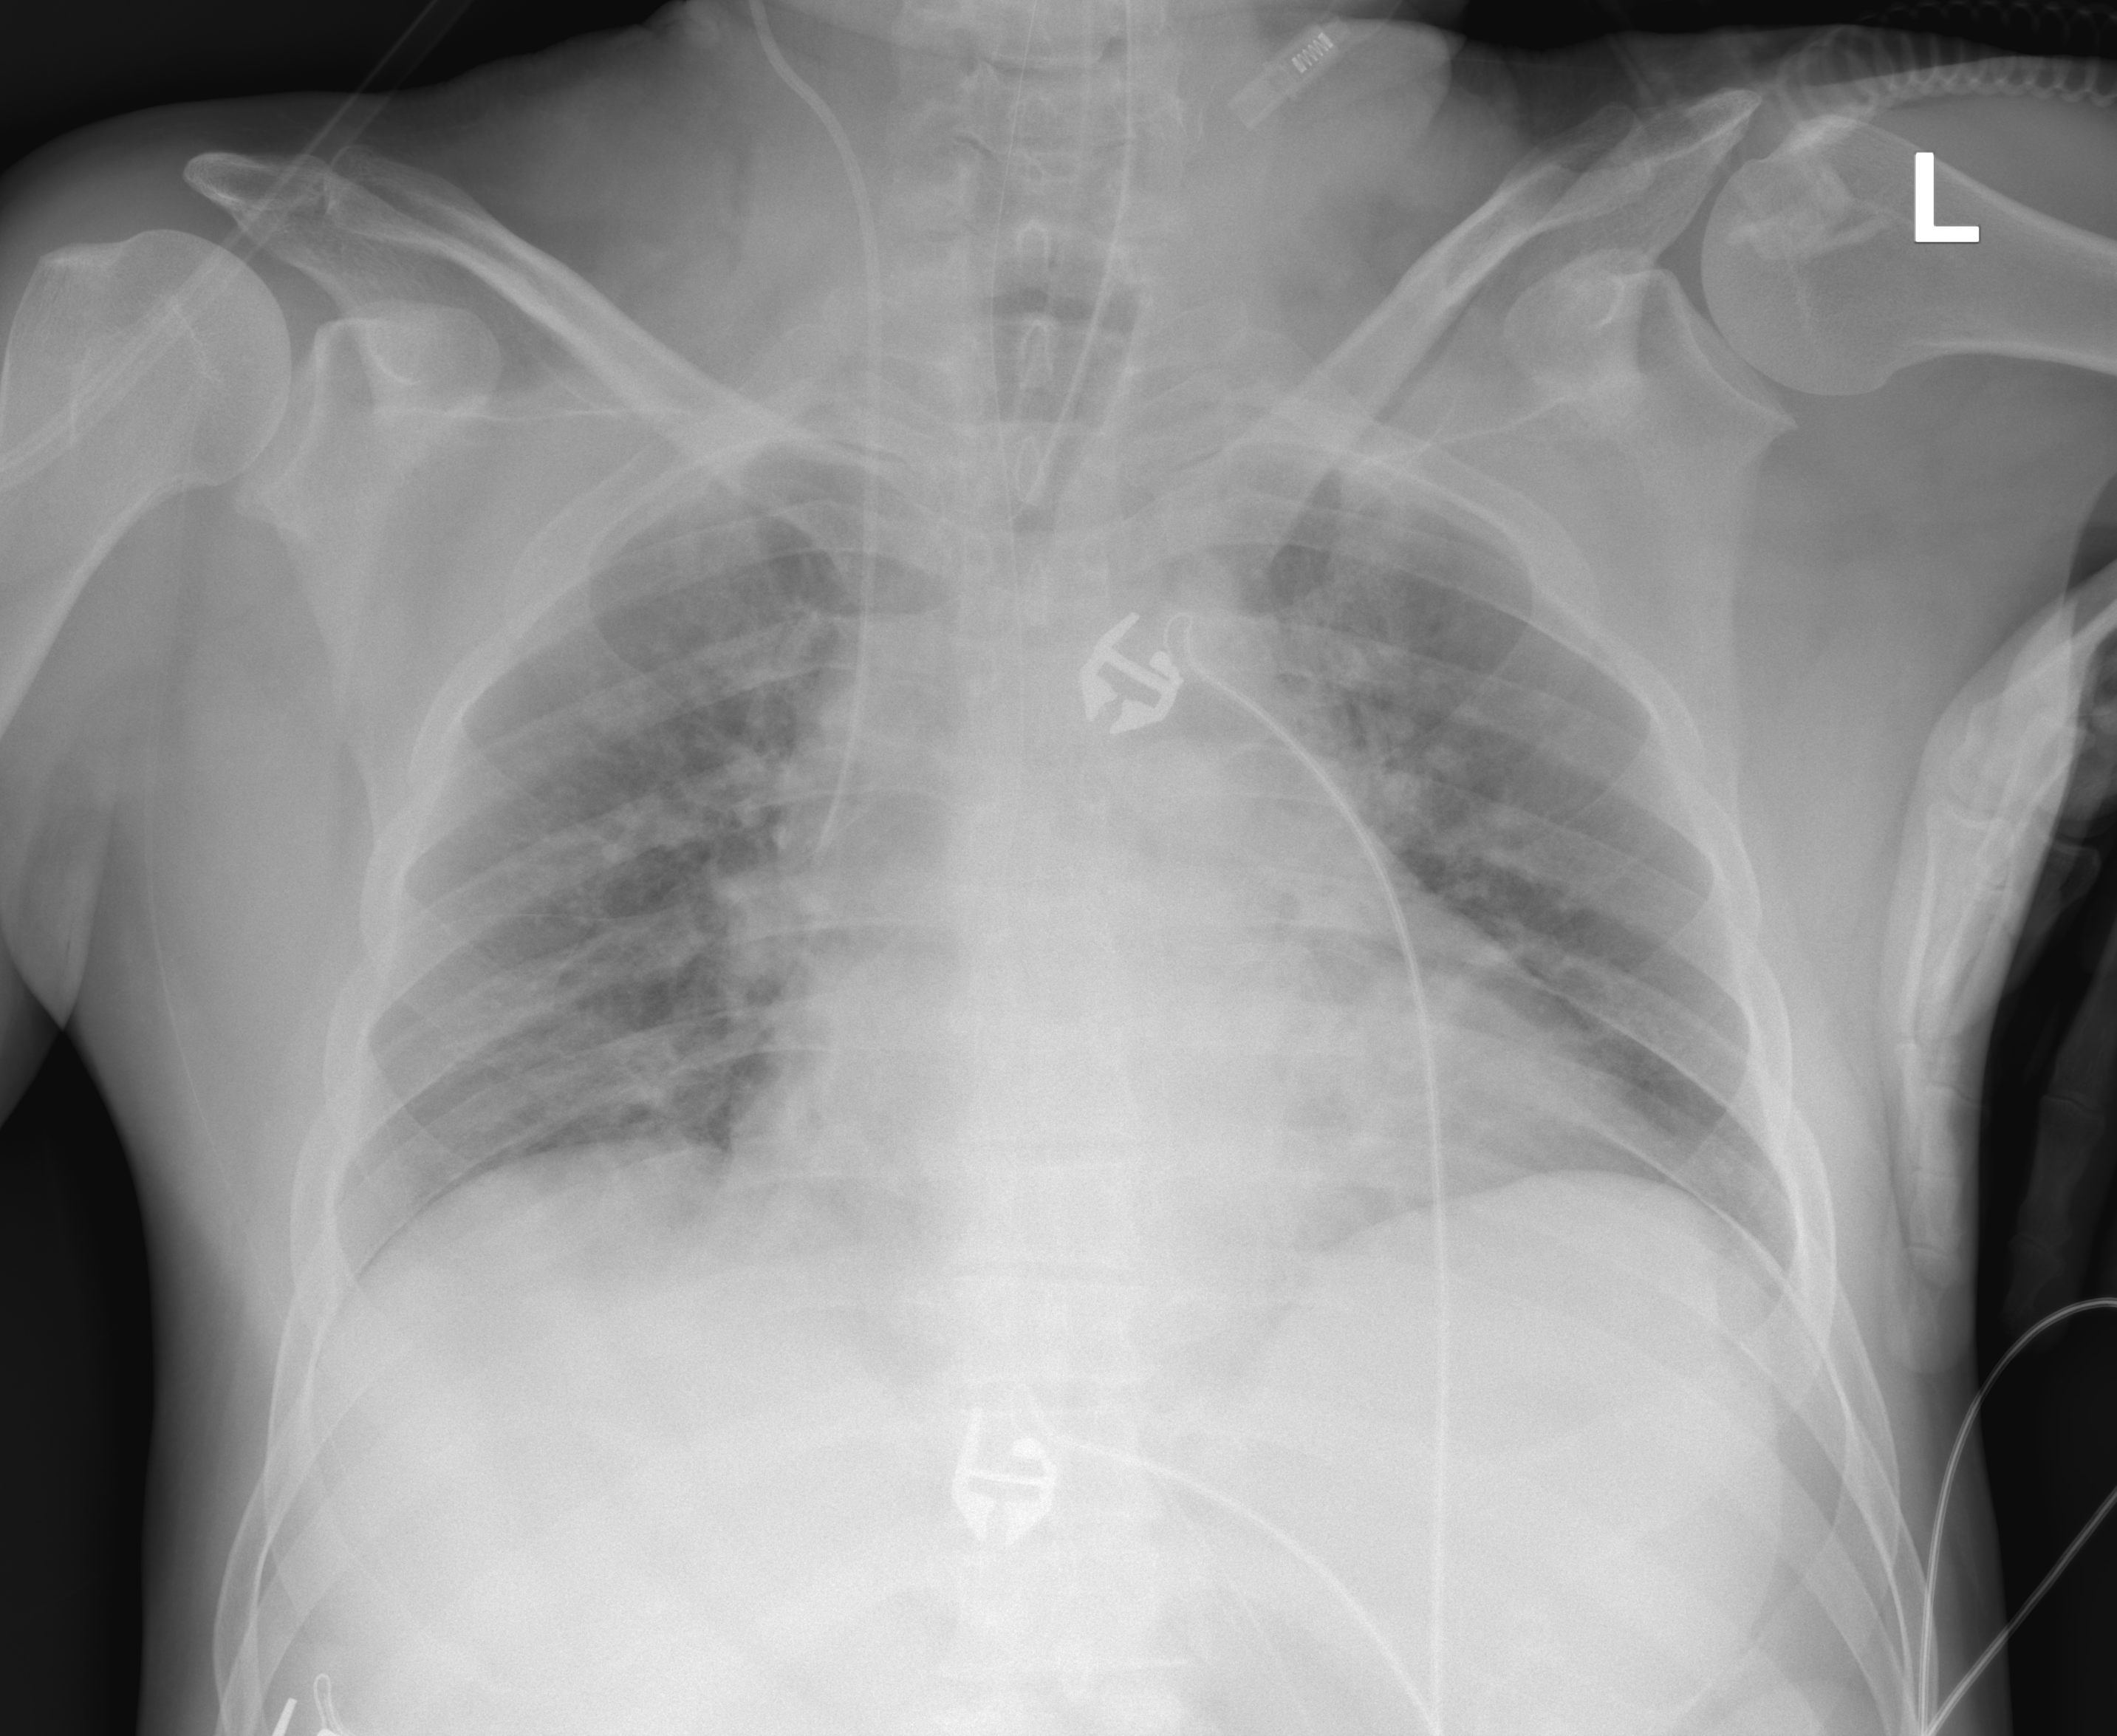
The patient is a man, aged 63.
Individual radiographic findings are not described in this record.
Plain film of the chest, AP view.
LABORATORY (SARS-CoV-2, nasopharyngeal swab):
Positive.
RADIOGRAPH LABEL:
Abnormal (finding recorded).